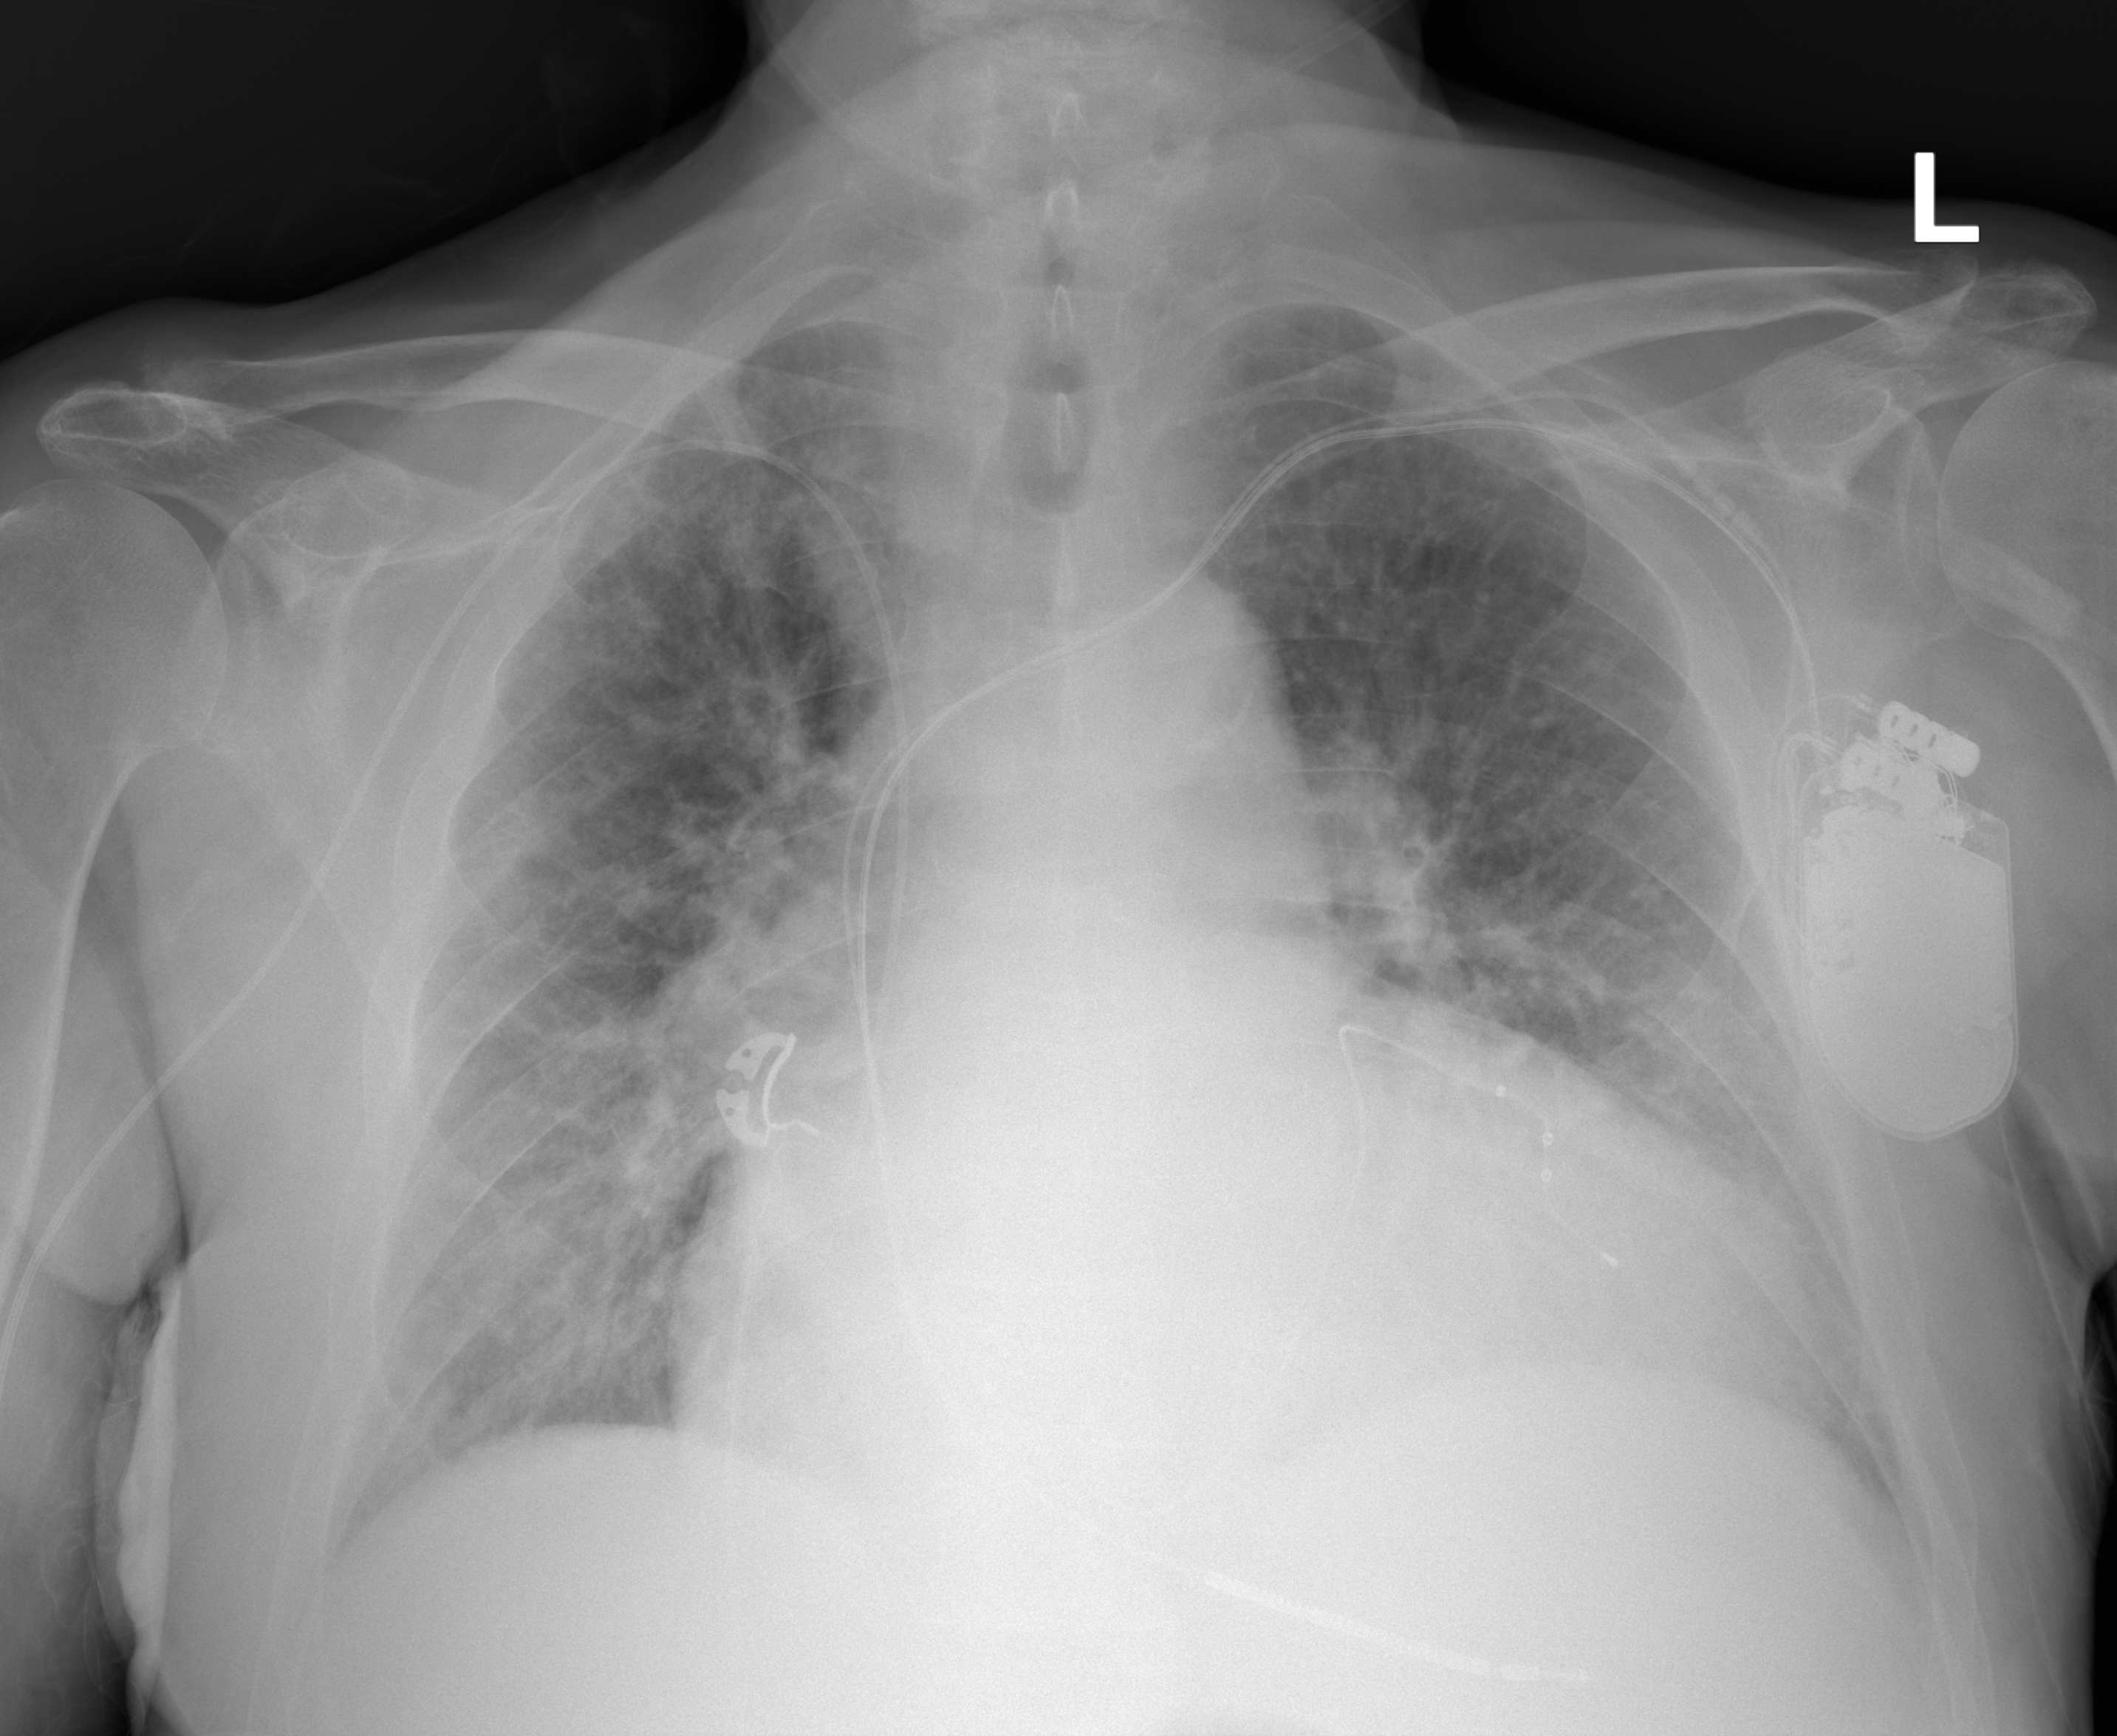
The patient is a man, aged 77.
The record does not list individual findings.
Examination: chest radiograph, single anteroposterior (AP) view.
SARS-CoV-2 swab:
Positive.
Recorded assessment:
Abnormal finding present.